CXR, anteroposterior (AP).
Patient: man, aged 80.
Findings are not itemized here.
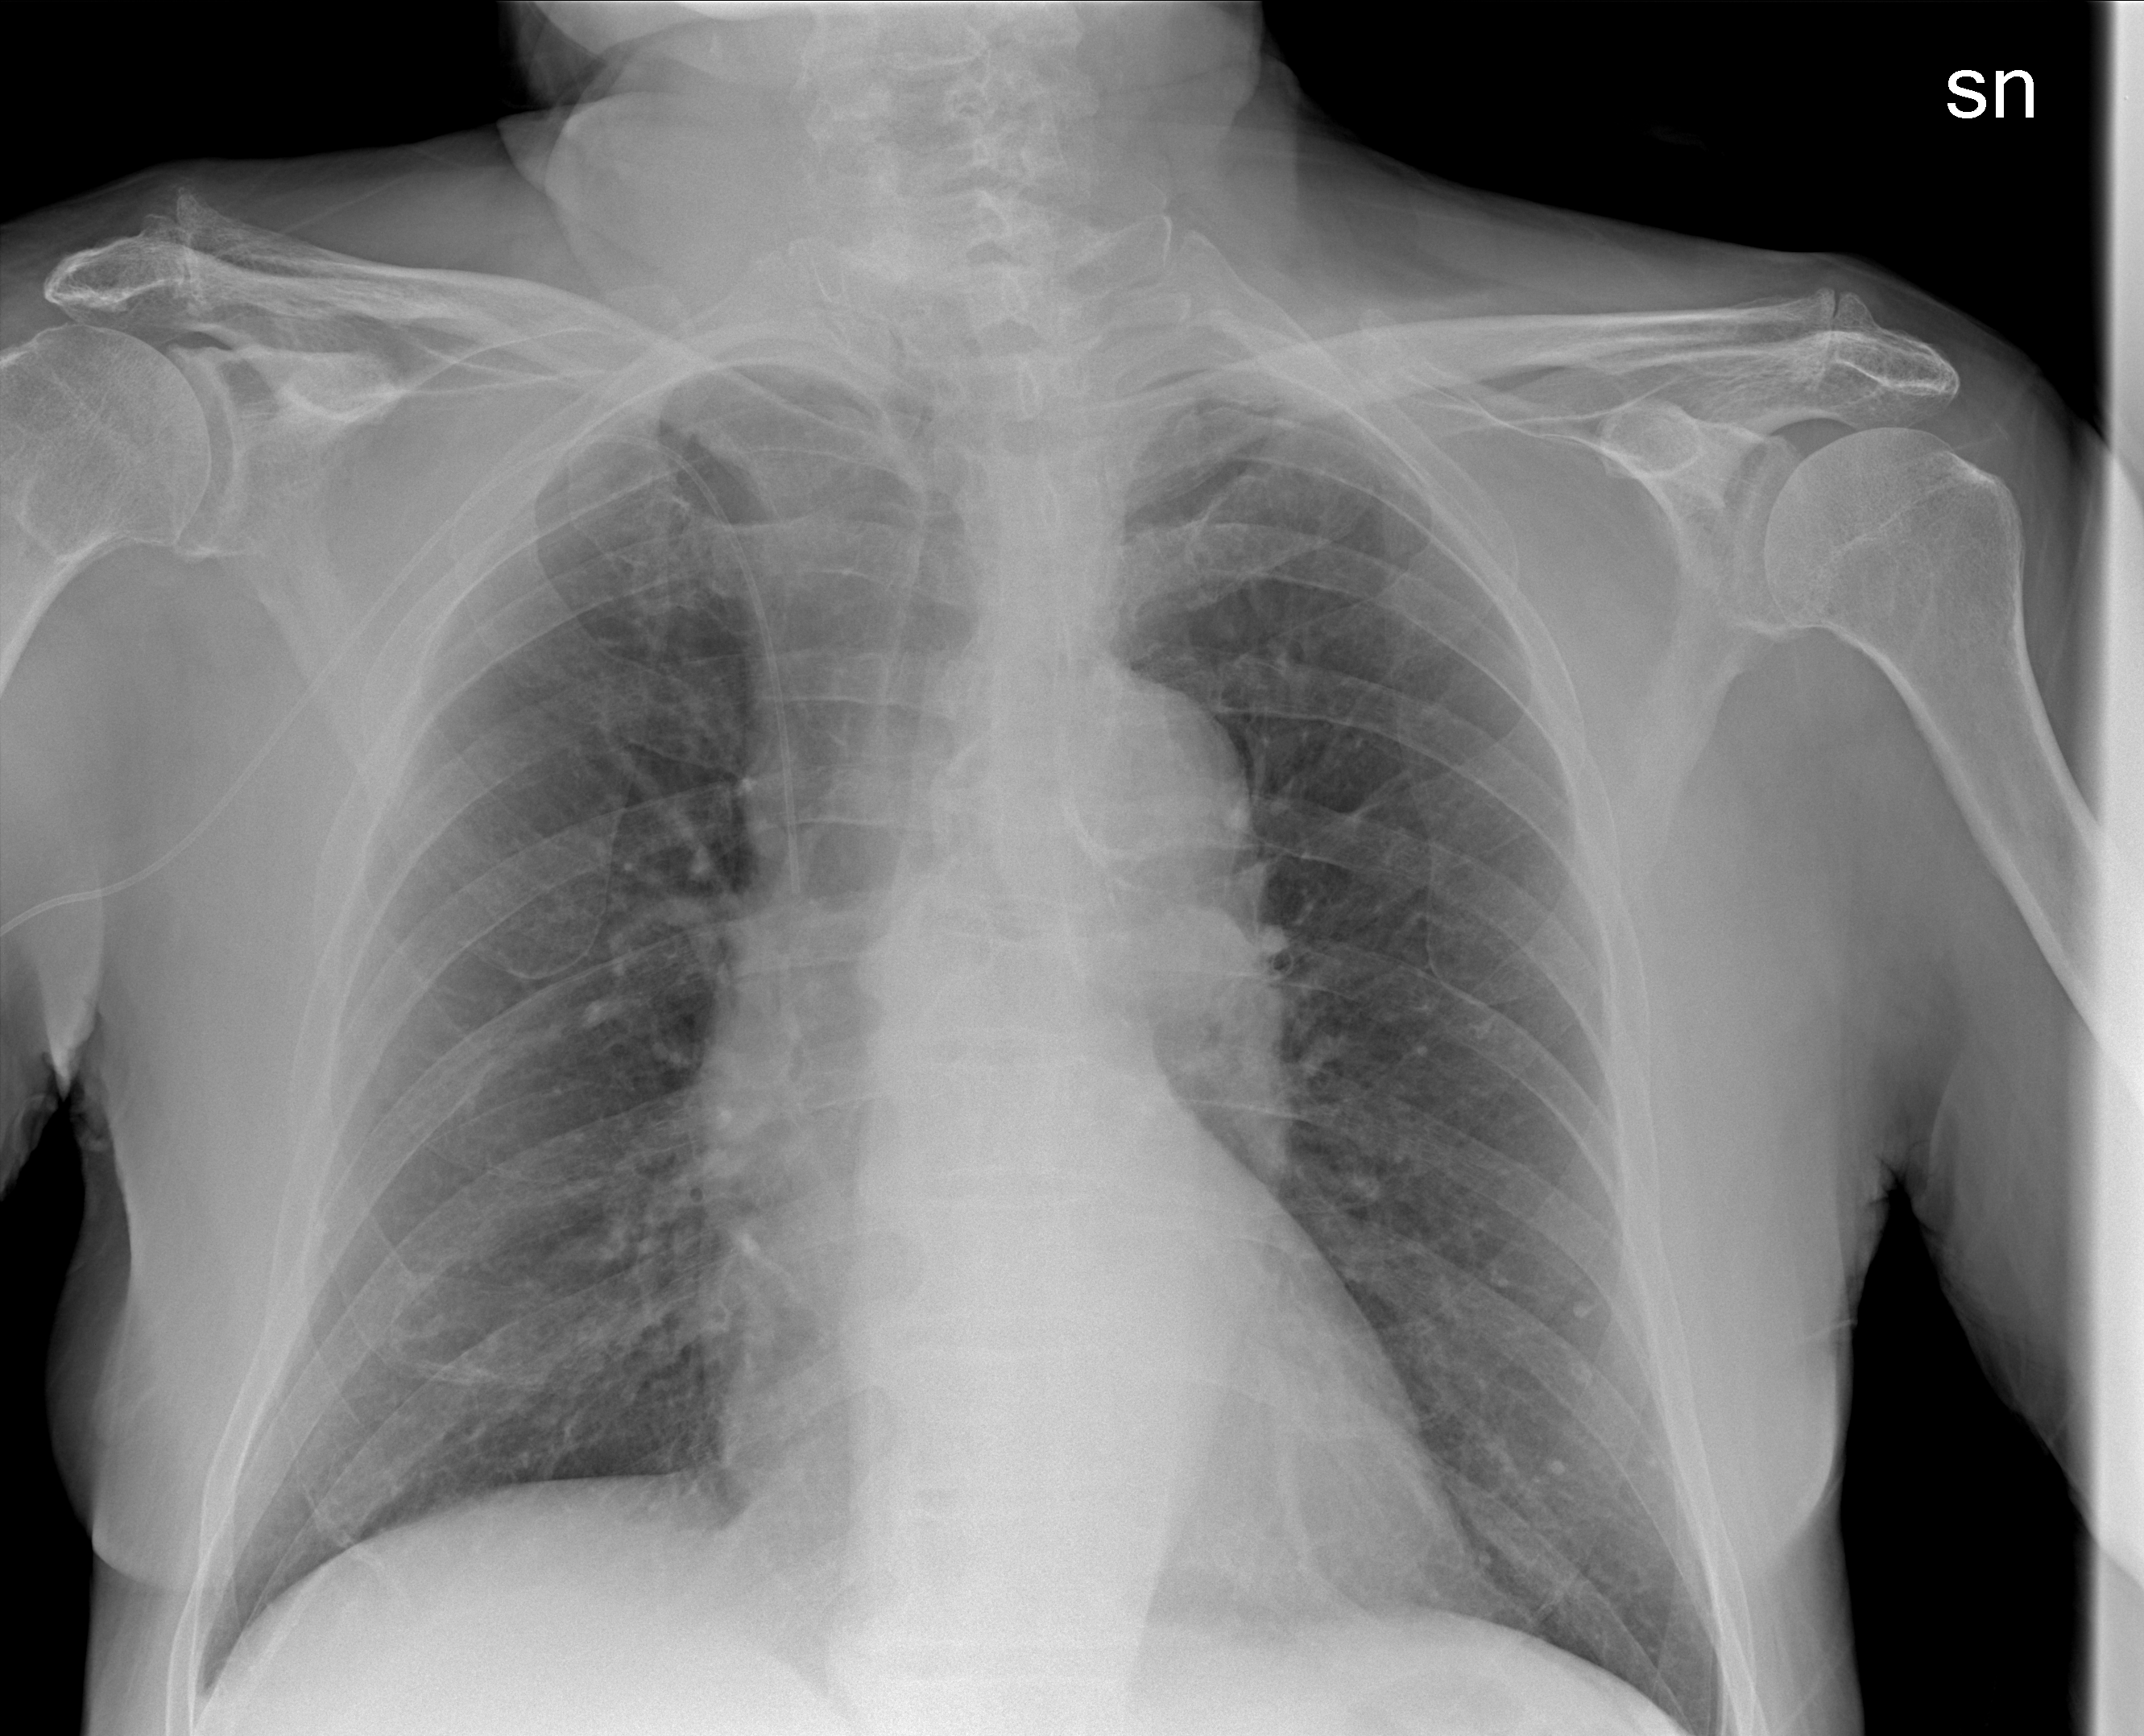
The radiologists saw no apparent lung abnormality.
The nasopharyngeal swab was positive for SARS-CoV-2.